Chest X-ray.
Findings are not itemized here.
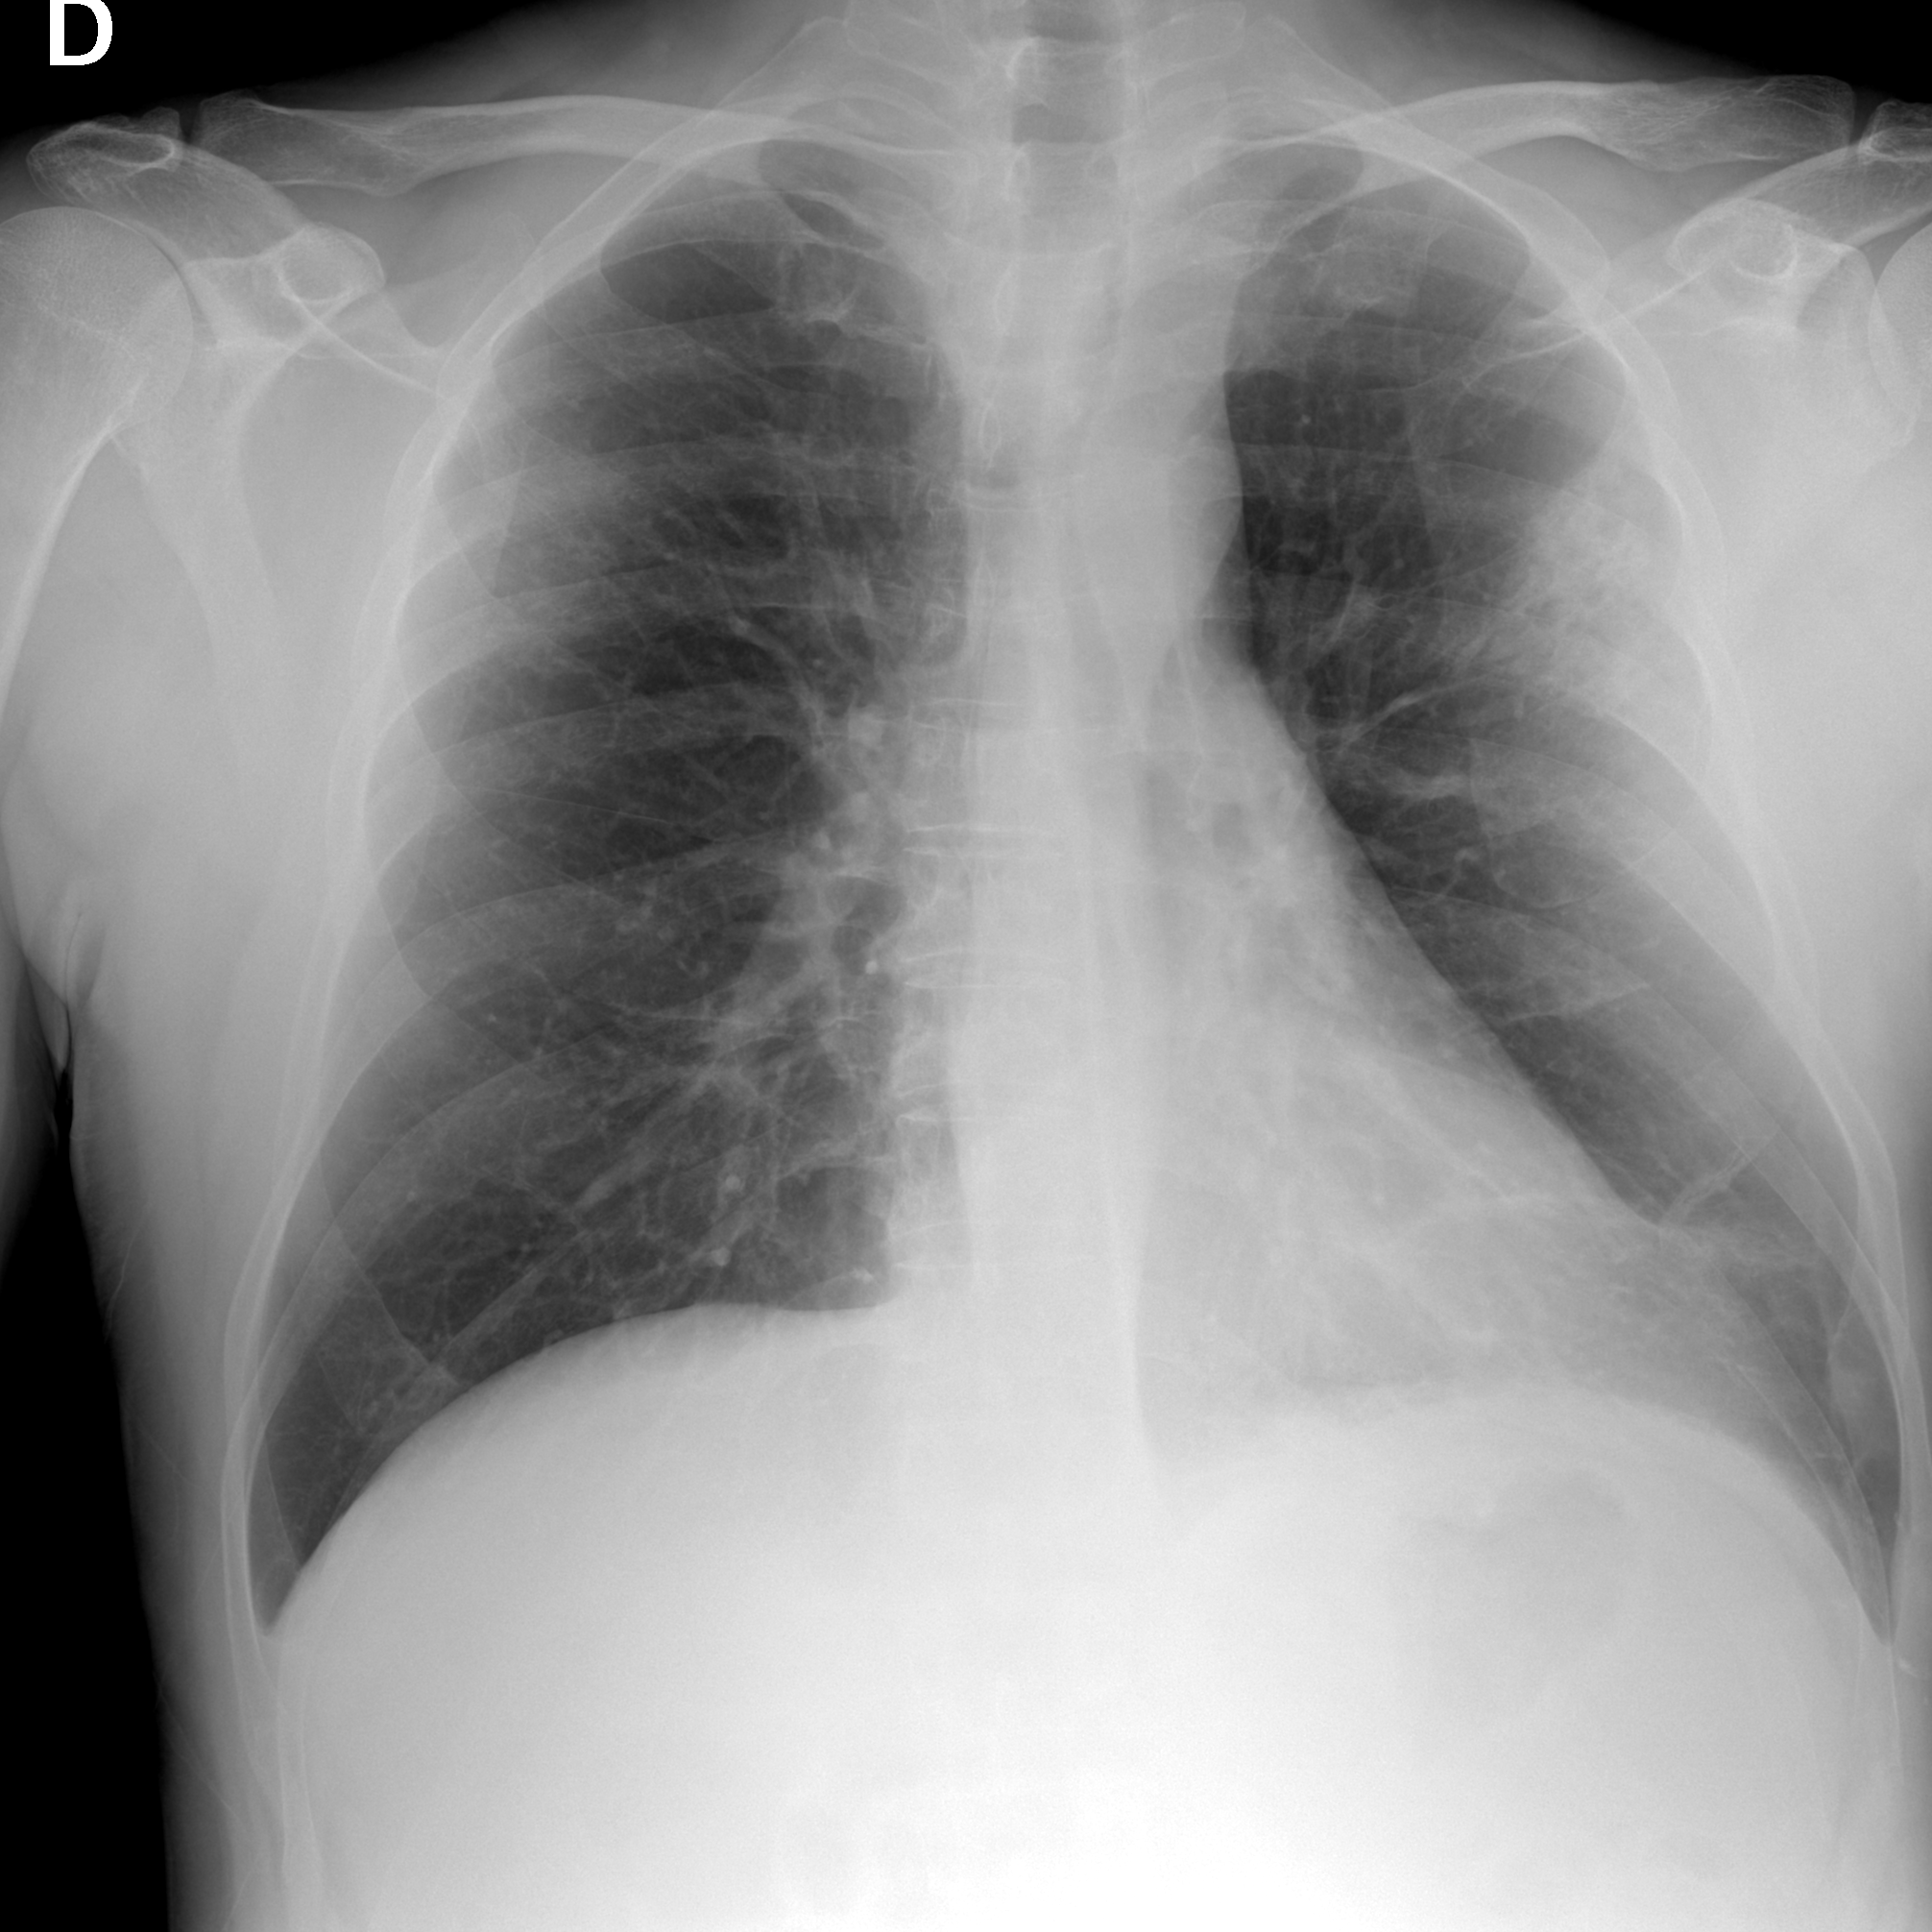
SARS-CoV-2 swab result: positive